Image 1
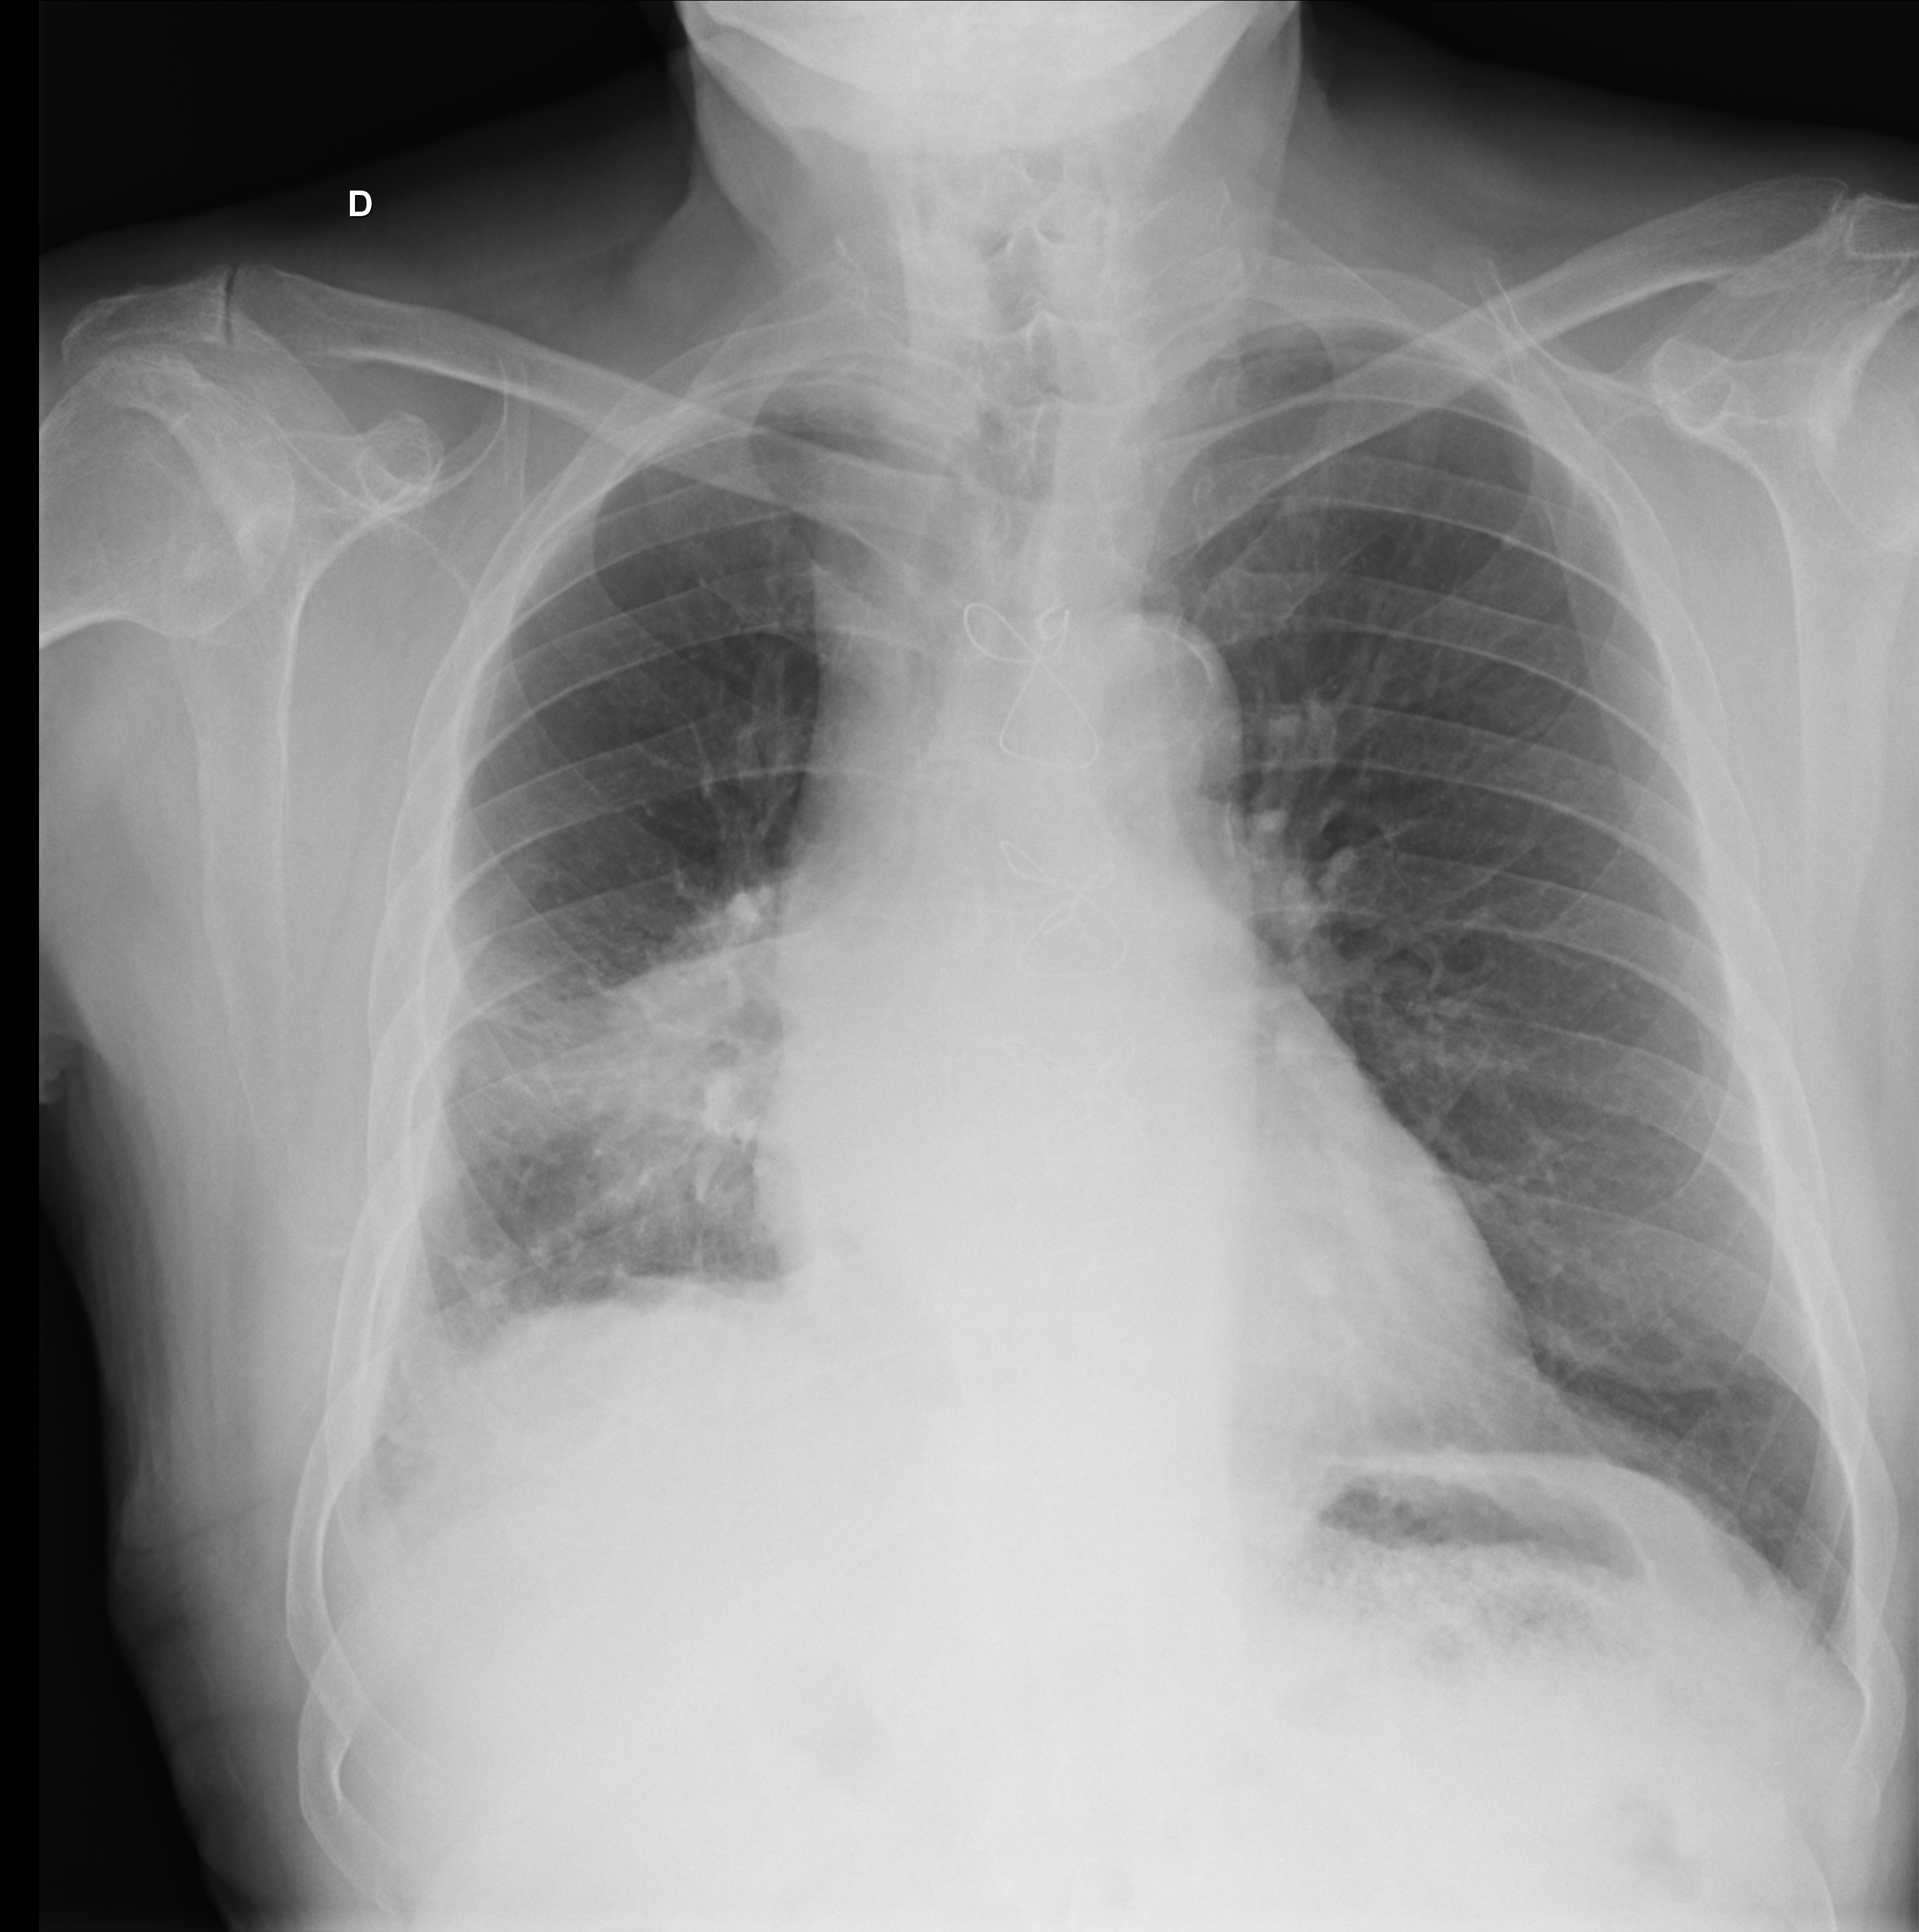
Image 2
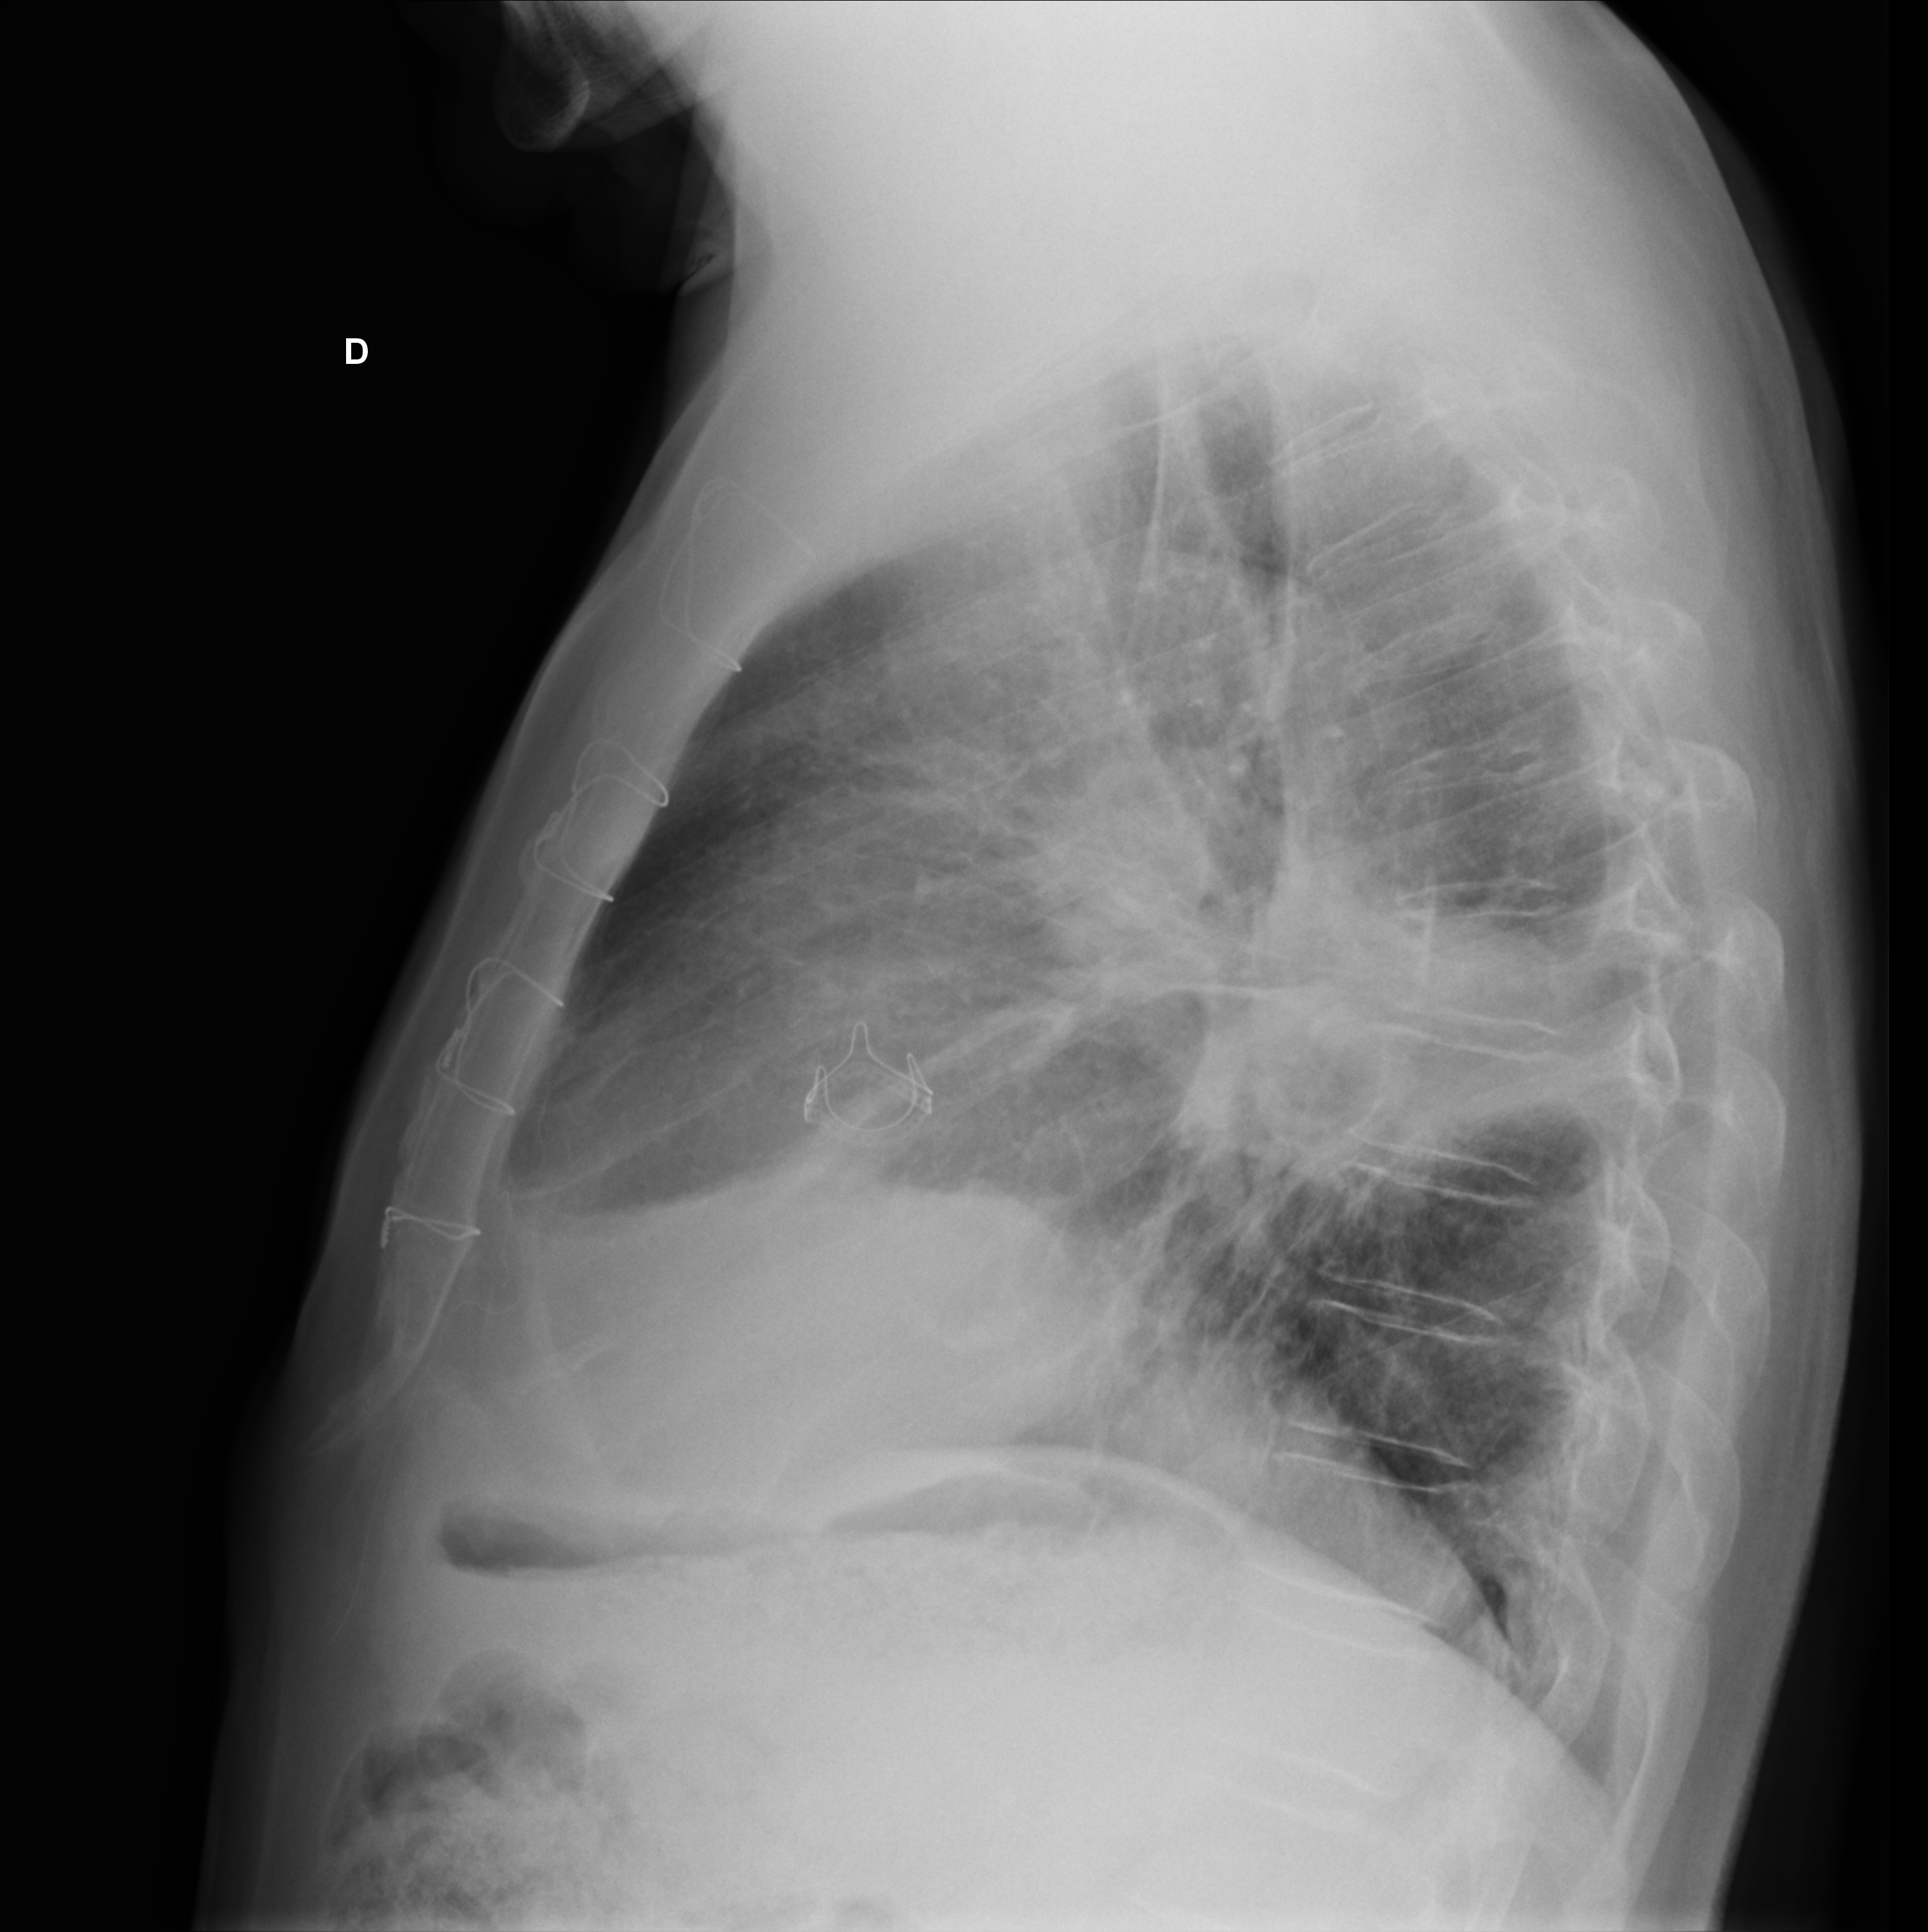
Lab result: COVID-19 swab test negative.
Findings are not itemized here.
{"exam": "chest radiograph", "projection": "lateral (Image 2)", "recorded_assessment": "radiological finding recorded"}